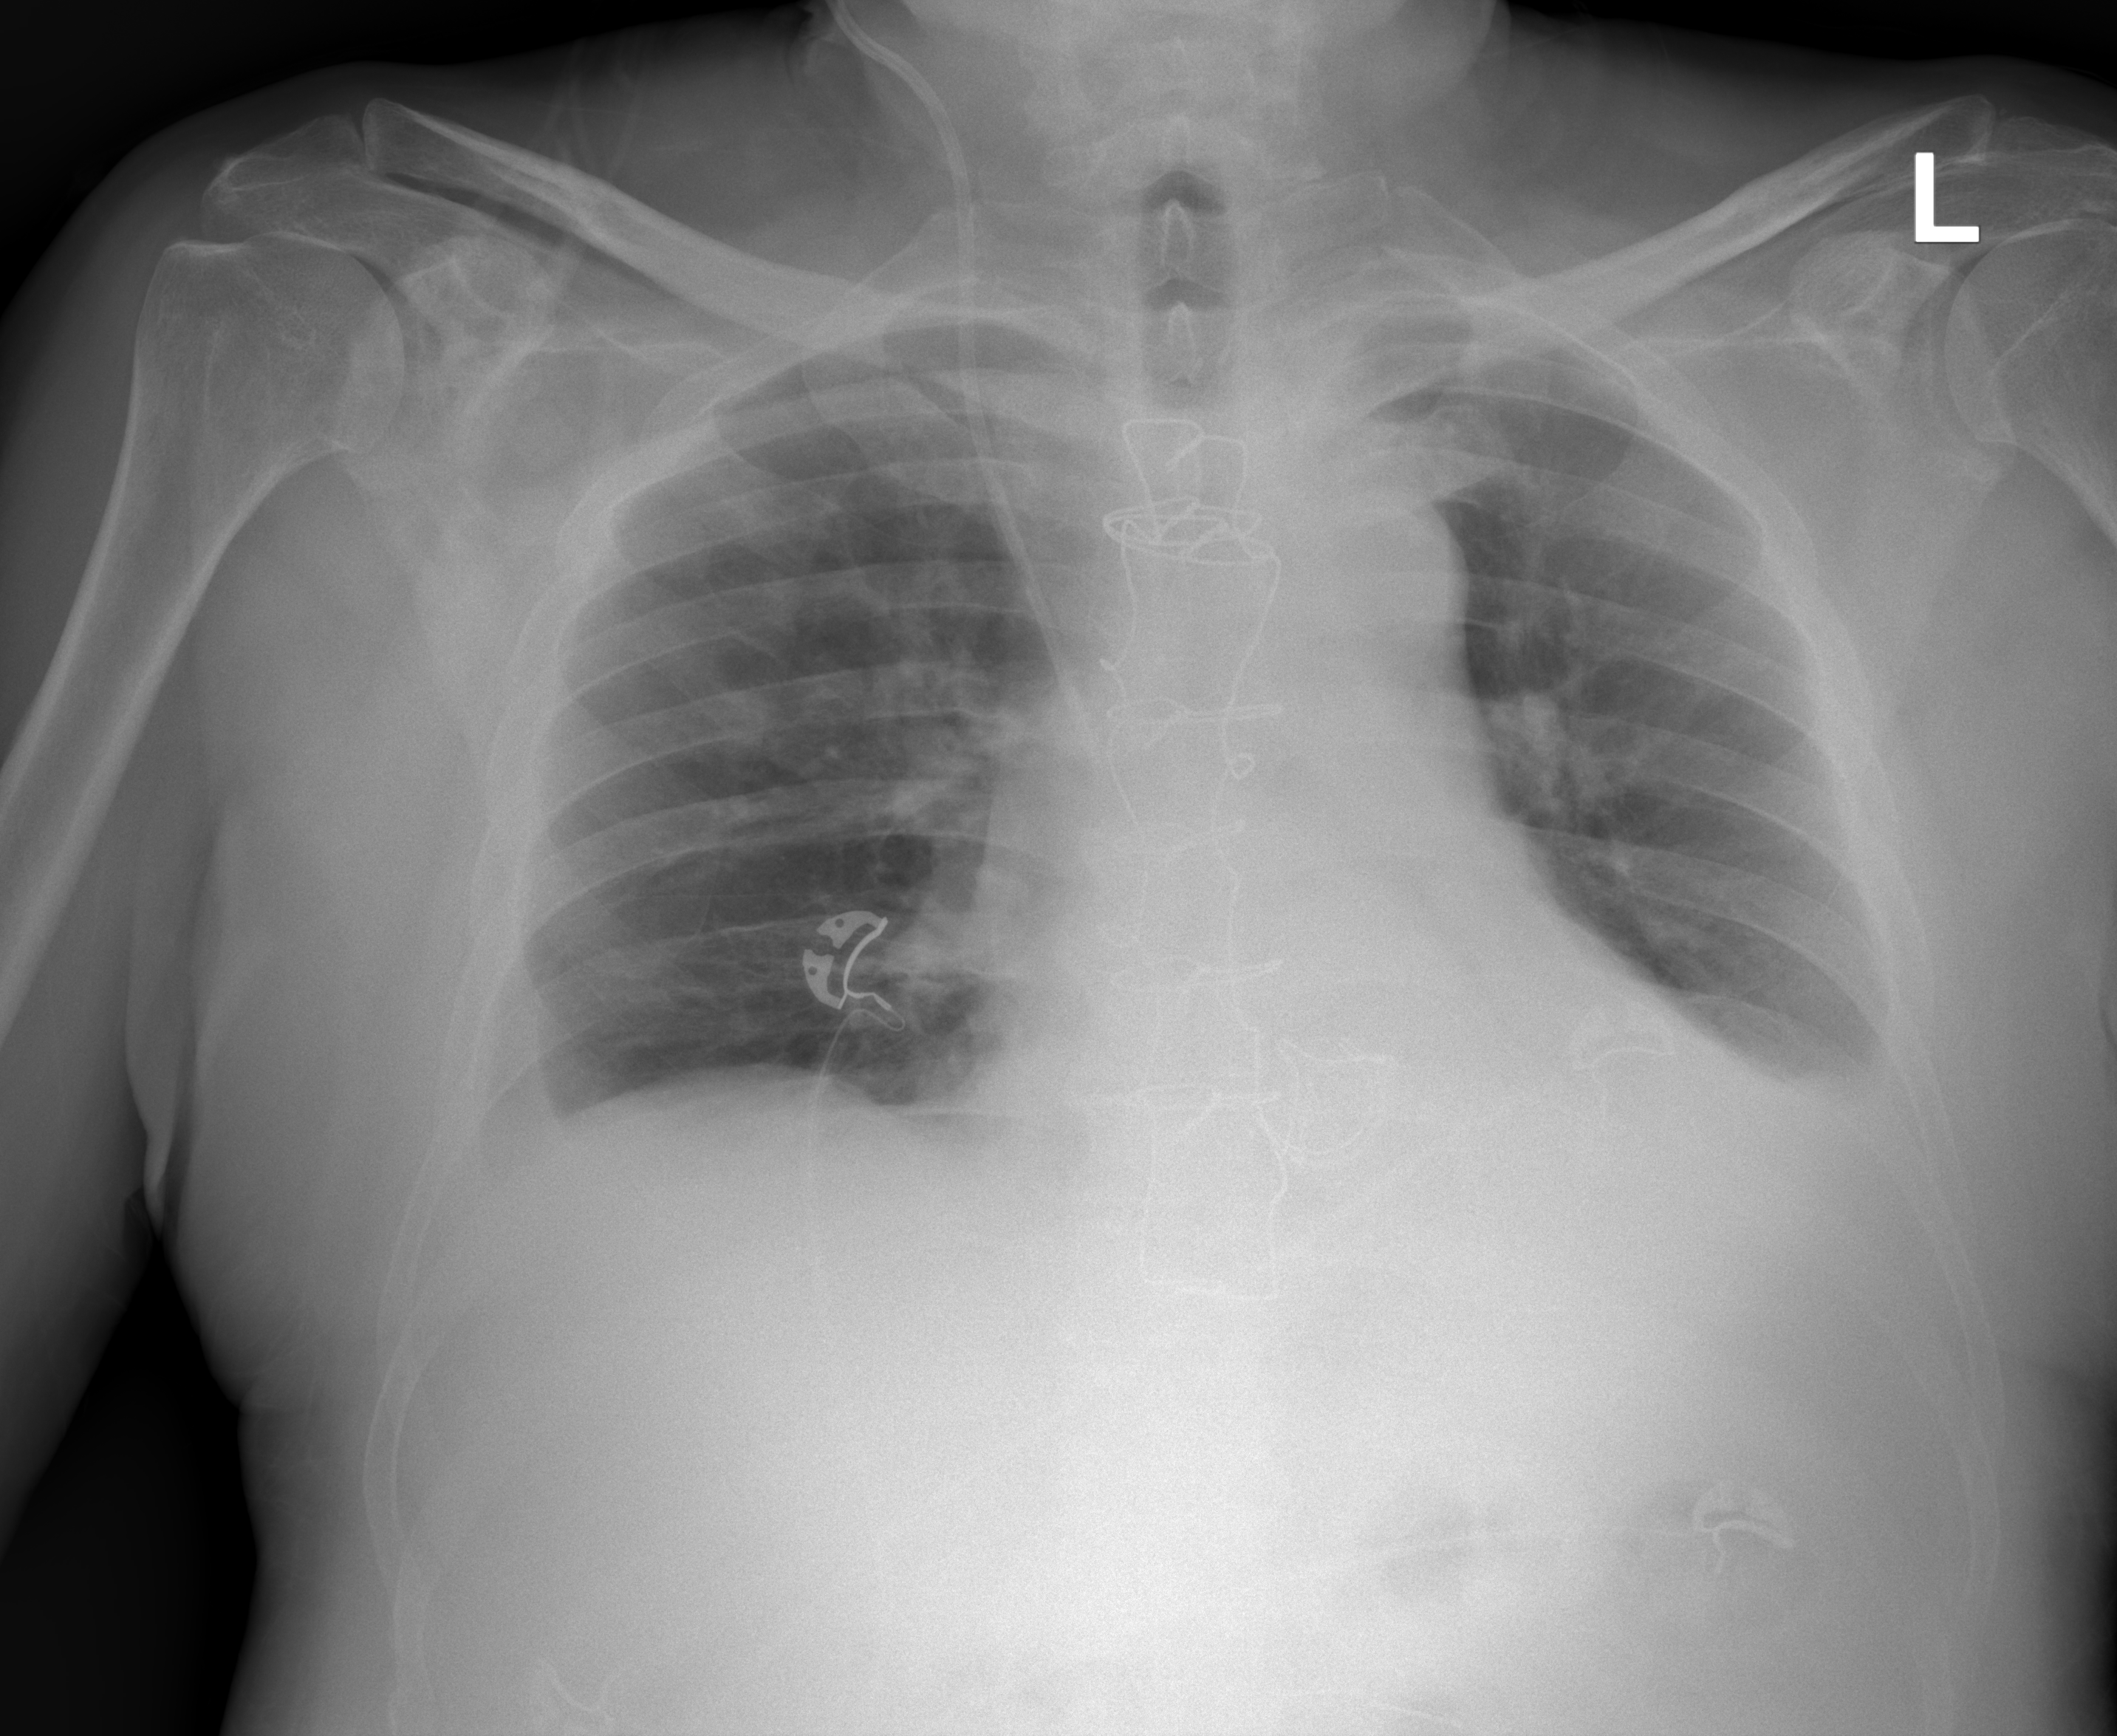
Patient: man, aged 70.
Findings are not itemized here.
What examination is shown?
Chest radiograph, AP view.
The patient's COVID-19 swab test came back positive.